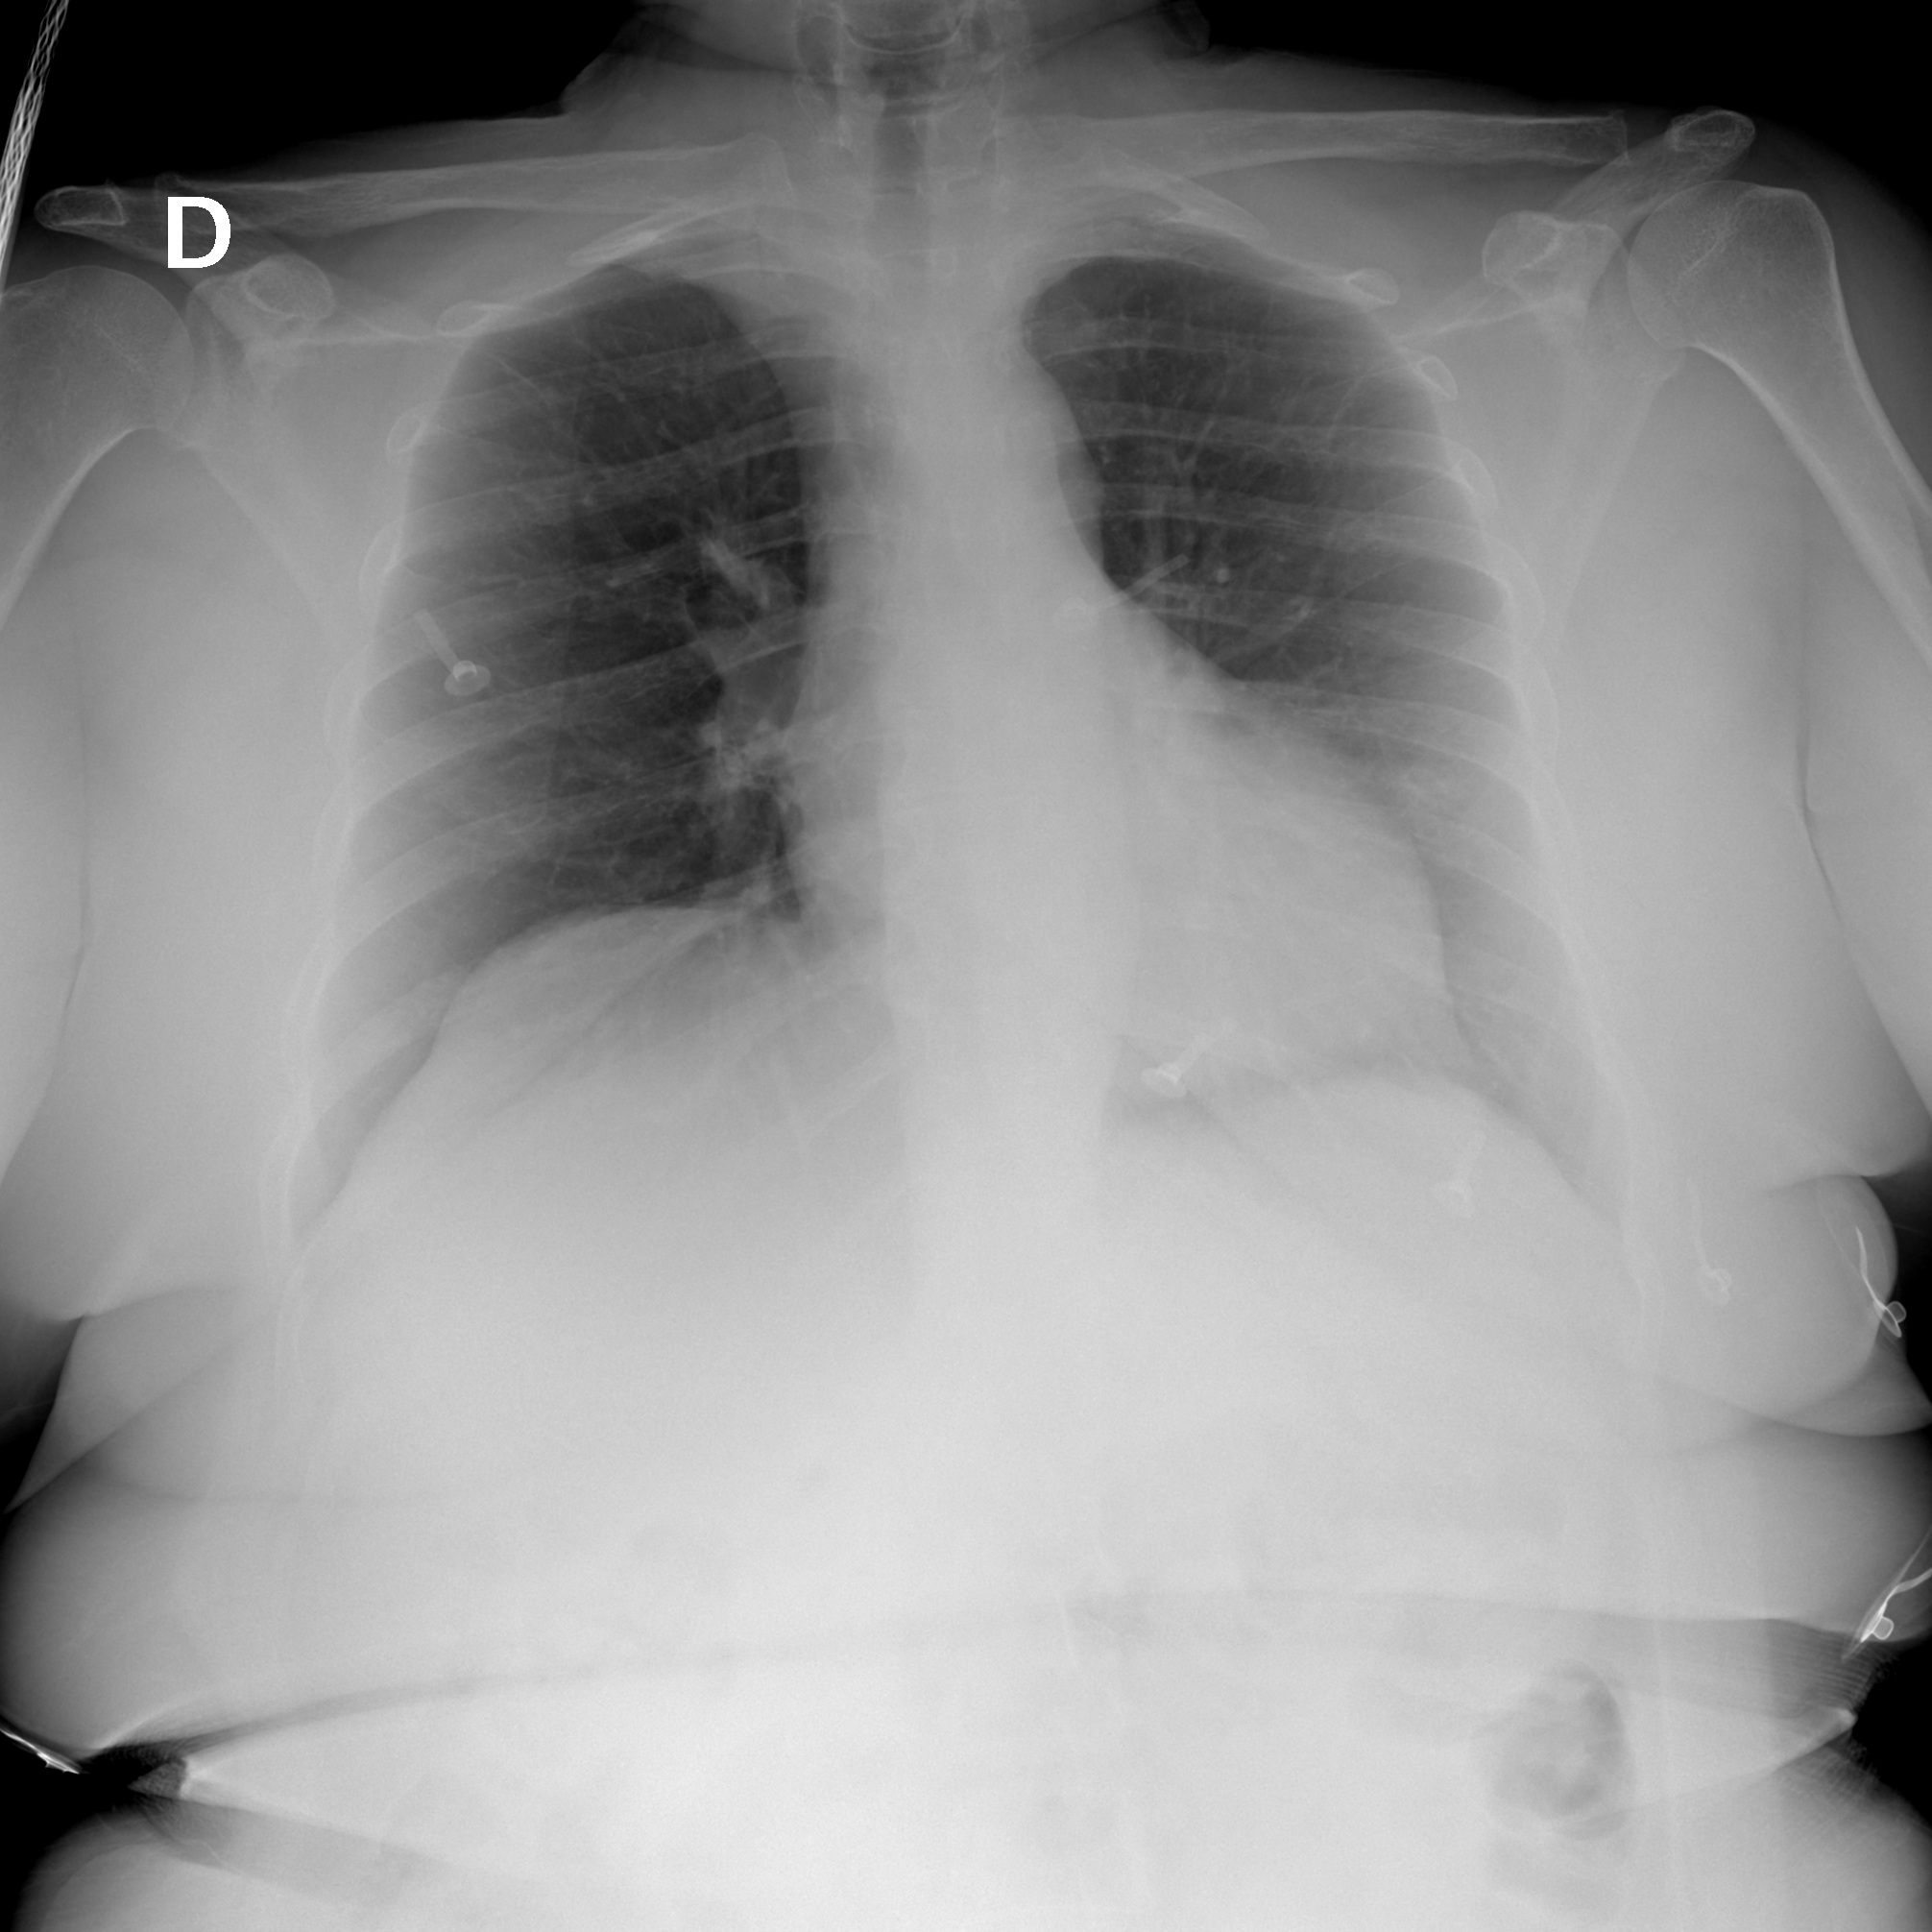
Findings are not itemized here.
Plain film of the chest, AP (anteroposterior) view.
The patient's COVID-19 swab test came back positive.